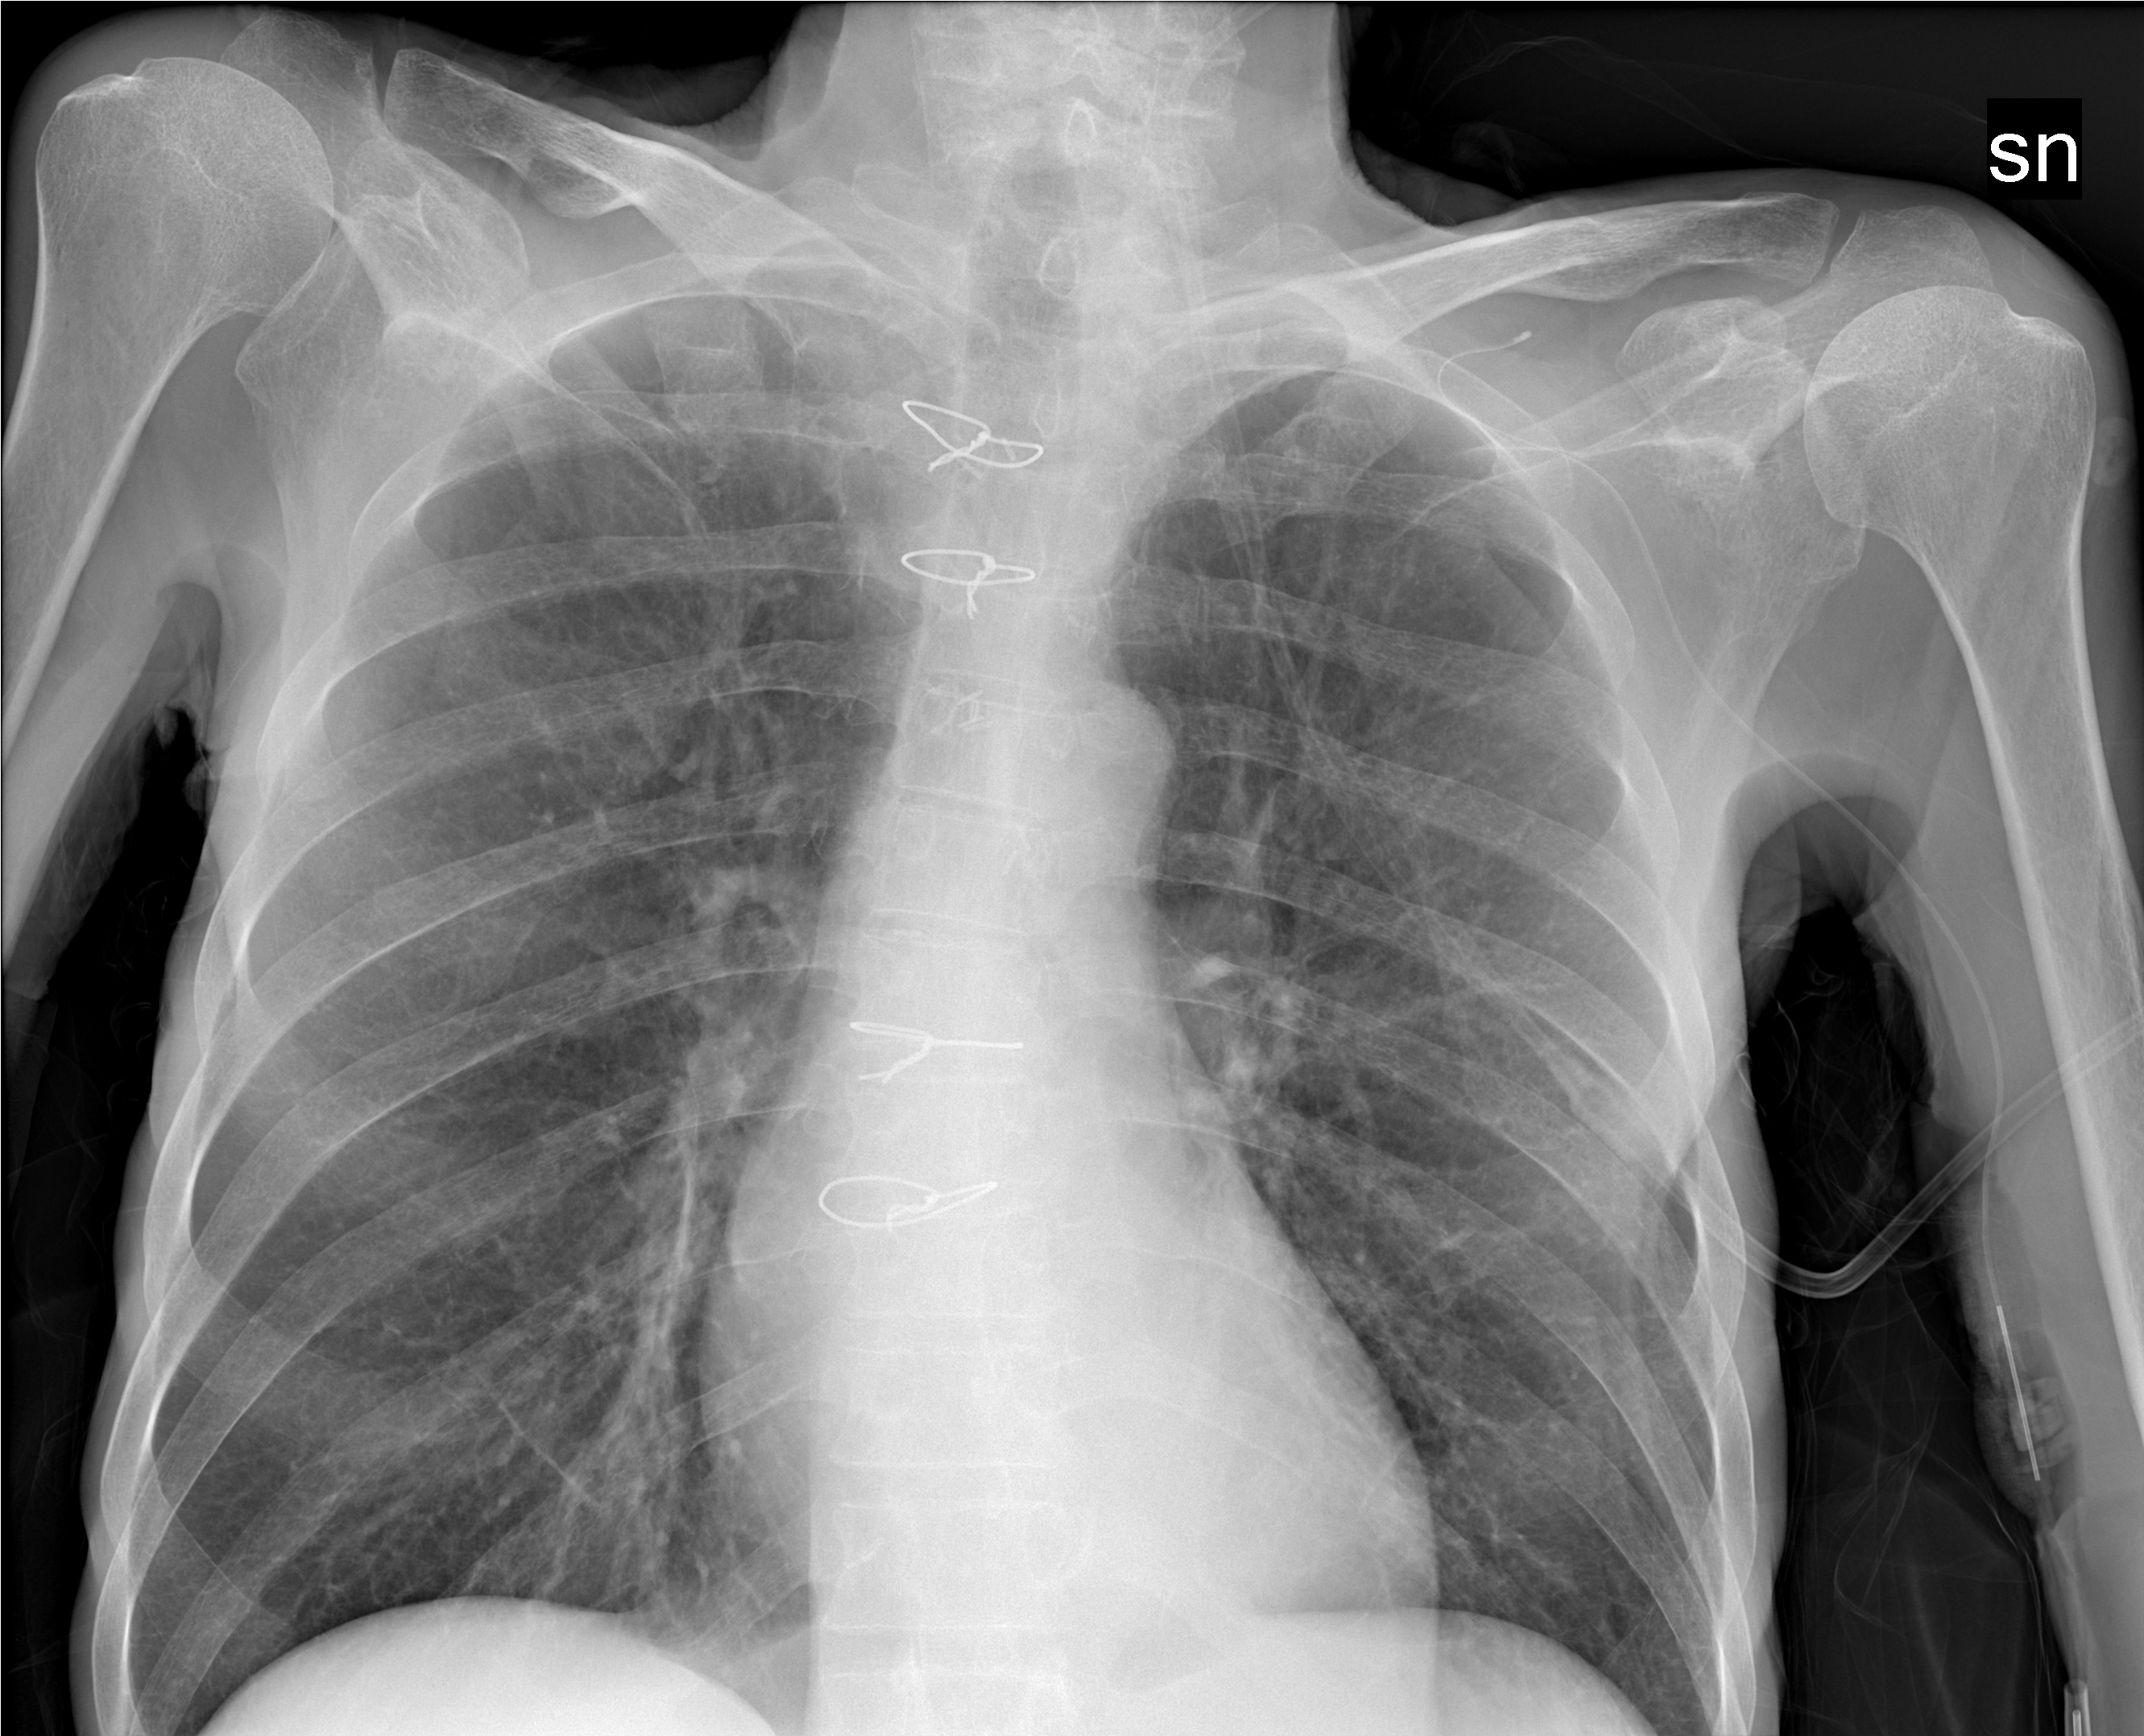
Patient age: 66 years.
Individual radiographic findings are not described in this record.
{
  "study": "chest X-ray",
  "view": "anteroposterior (AP)",
  "patient_sex": "male",
  "sars_cov_2_swab": "positive (virus detected)",
  "radiologist_label": "no apparent lung abnormality"
}